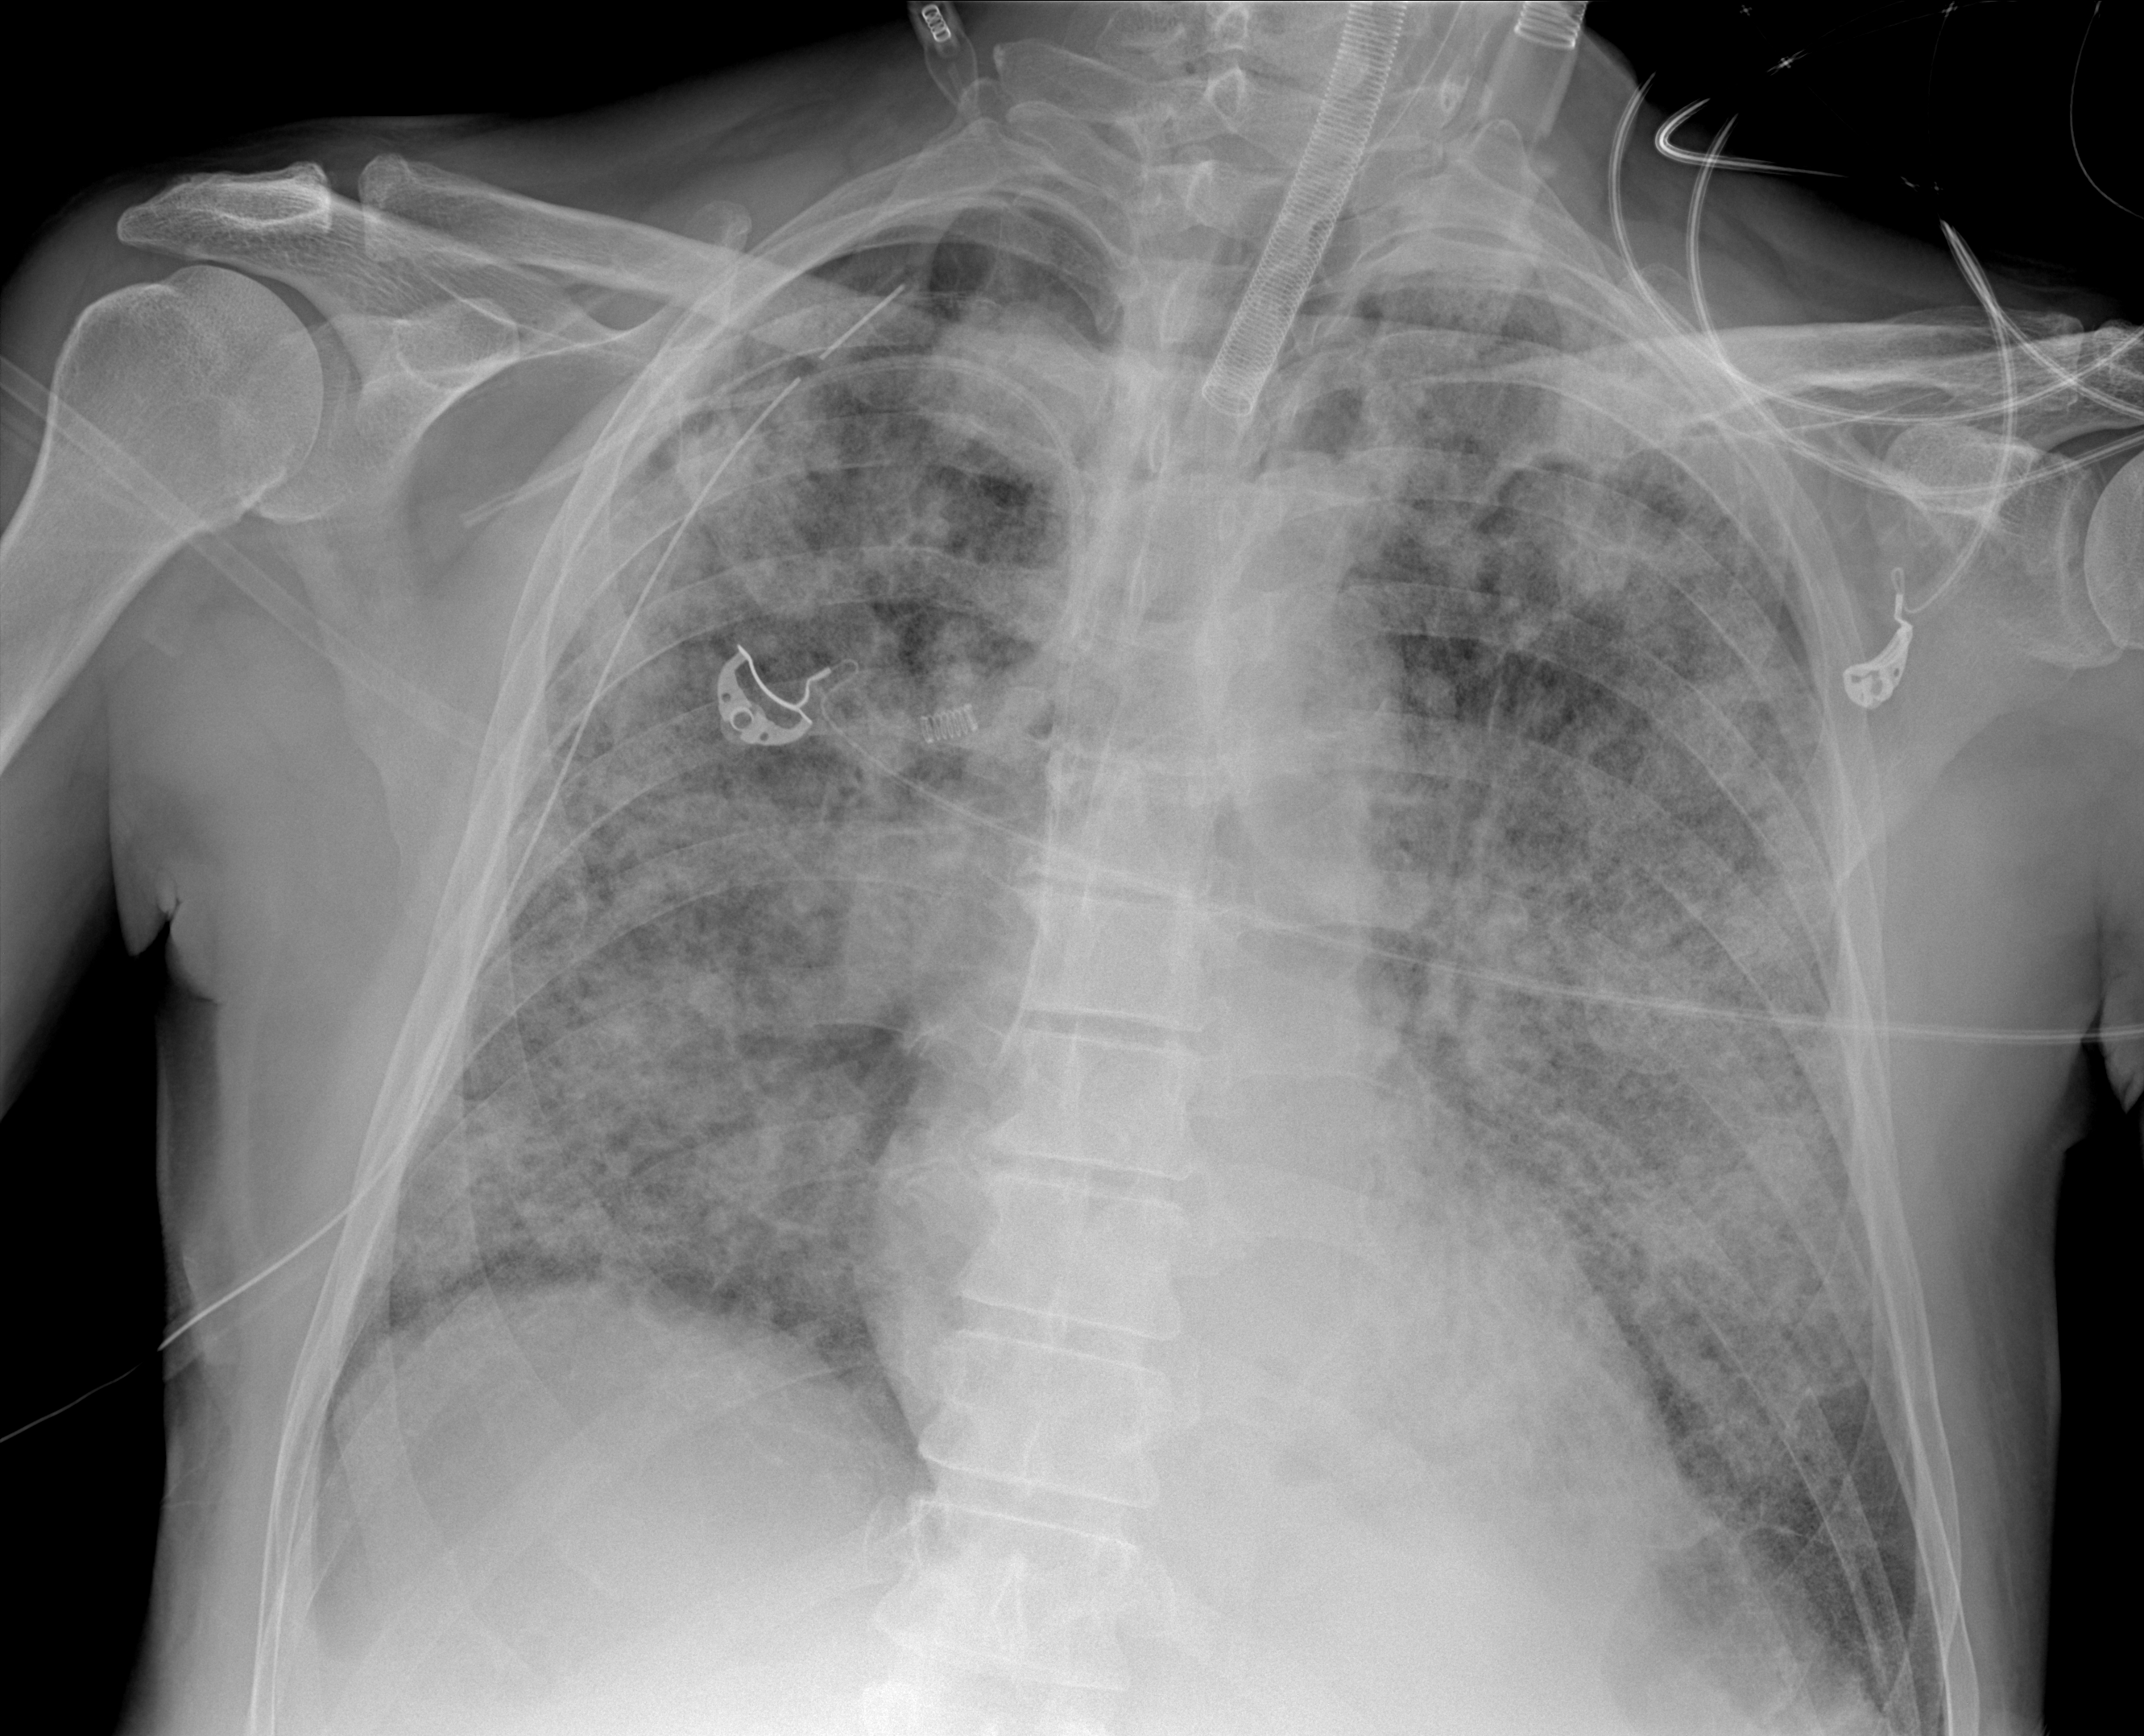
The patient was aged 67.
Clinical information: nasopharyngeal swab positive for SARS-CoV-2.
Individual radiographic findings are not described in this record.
{"study": "chest X-ray", "view": "AP (anteroposterior)", "patient_sex": "male", "radiologist_label": "abnormal (finding recorded)"}